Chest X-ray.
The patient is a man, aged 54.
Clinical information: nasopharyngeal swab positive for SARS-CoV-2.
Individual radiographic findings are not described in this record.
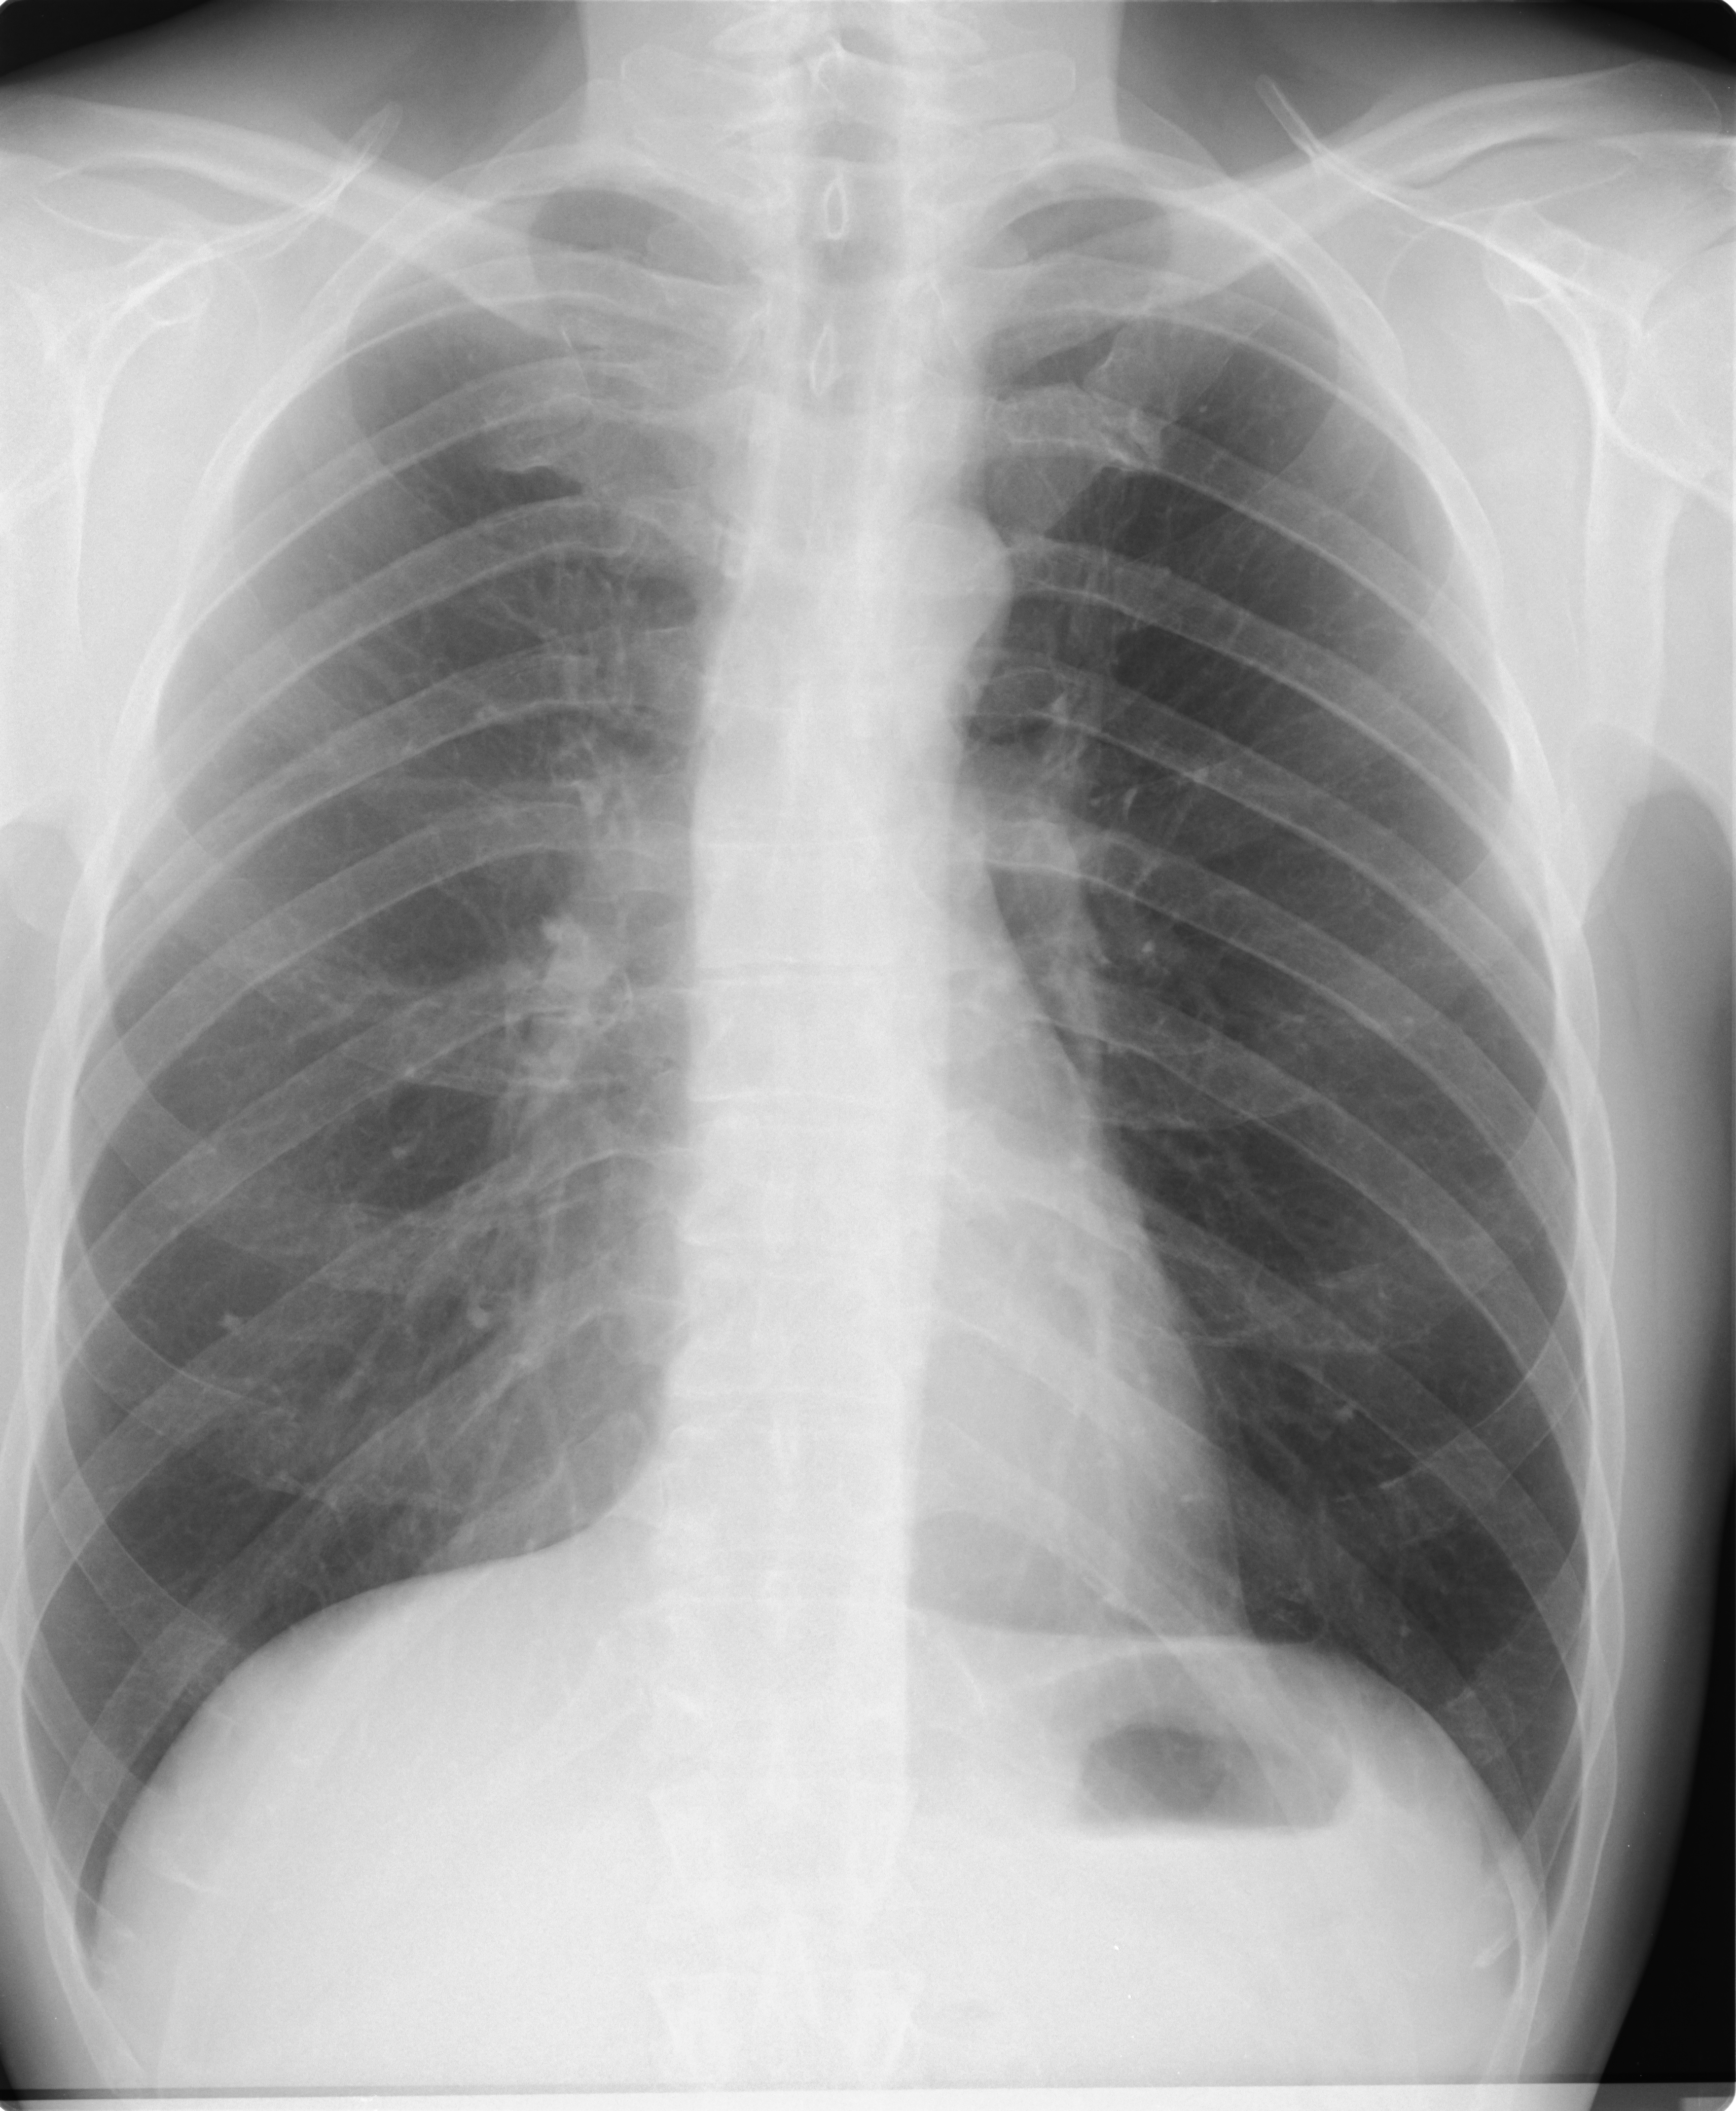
Review by radiologists found no apparent lung pathology.